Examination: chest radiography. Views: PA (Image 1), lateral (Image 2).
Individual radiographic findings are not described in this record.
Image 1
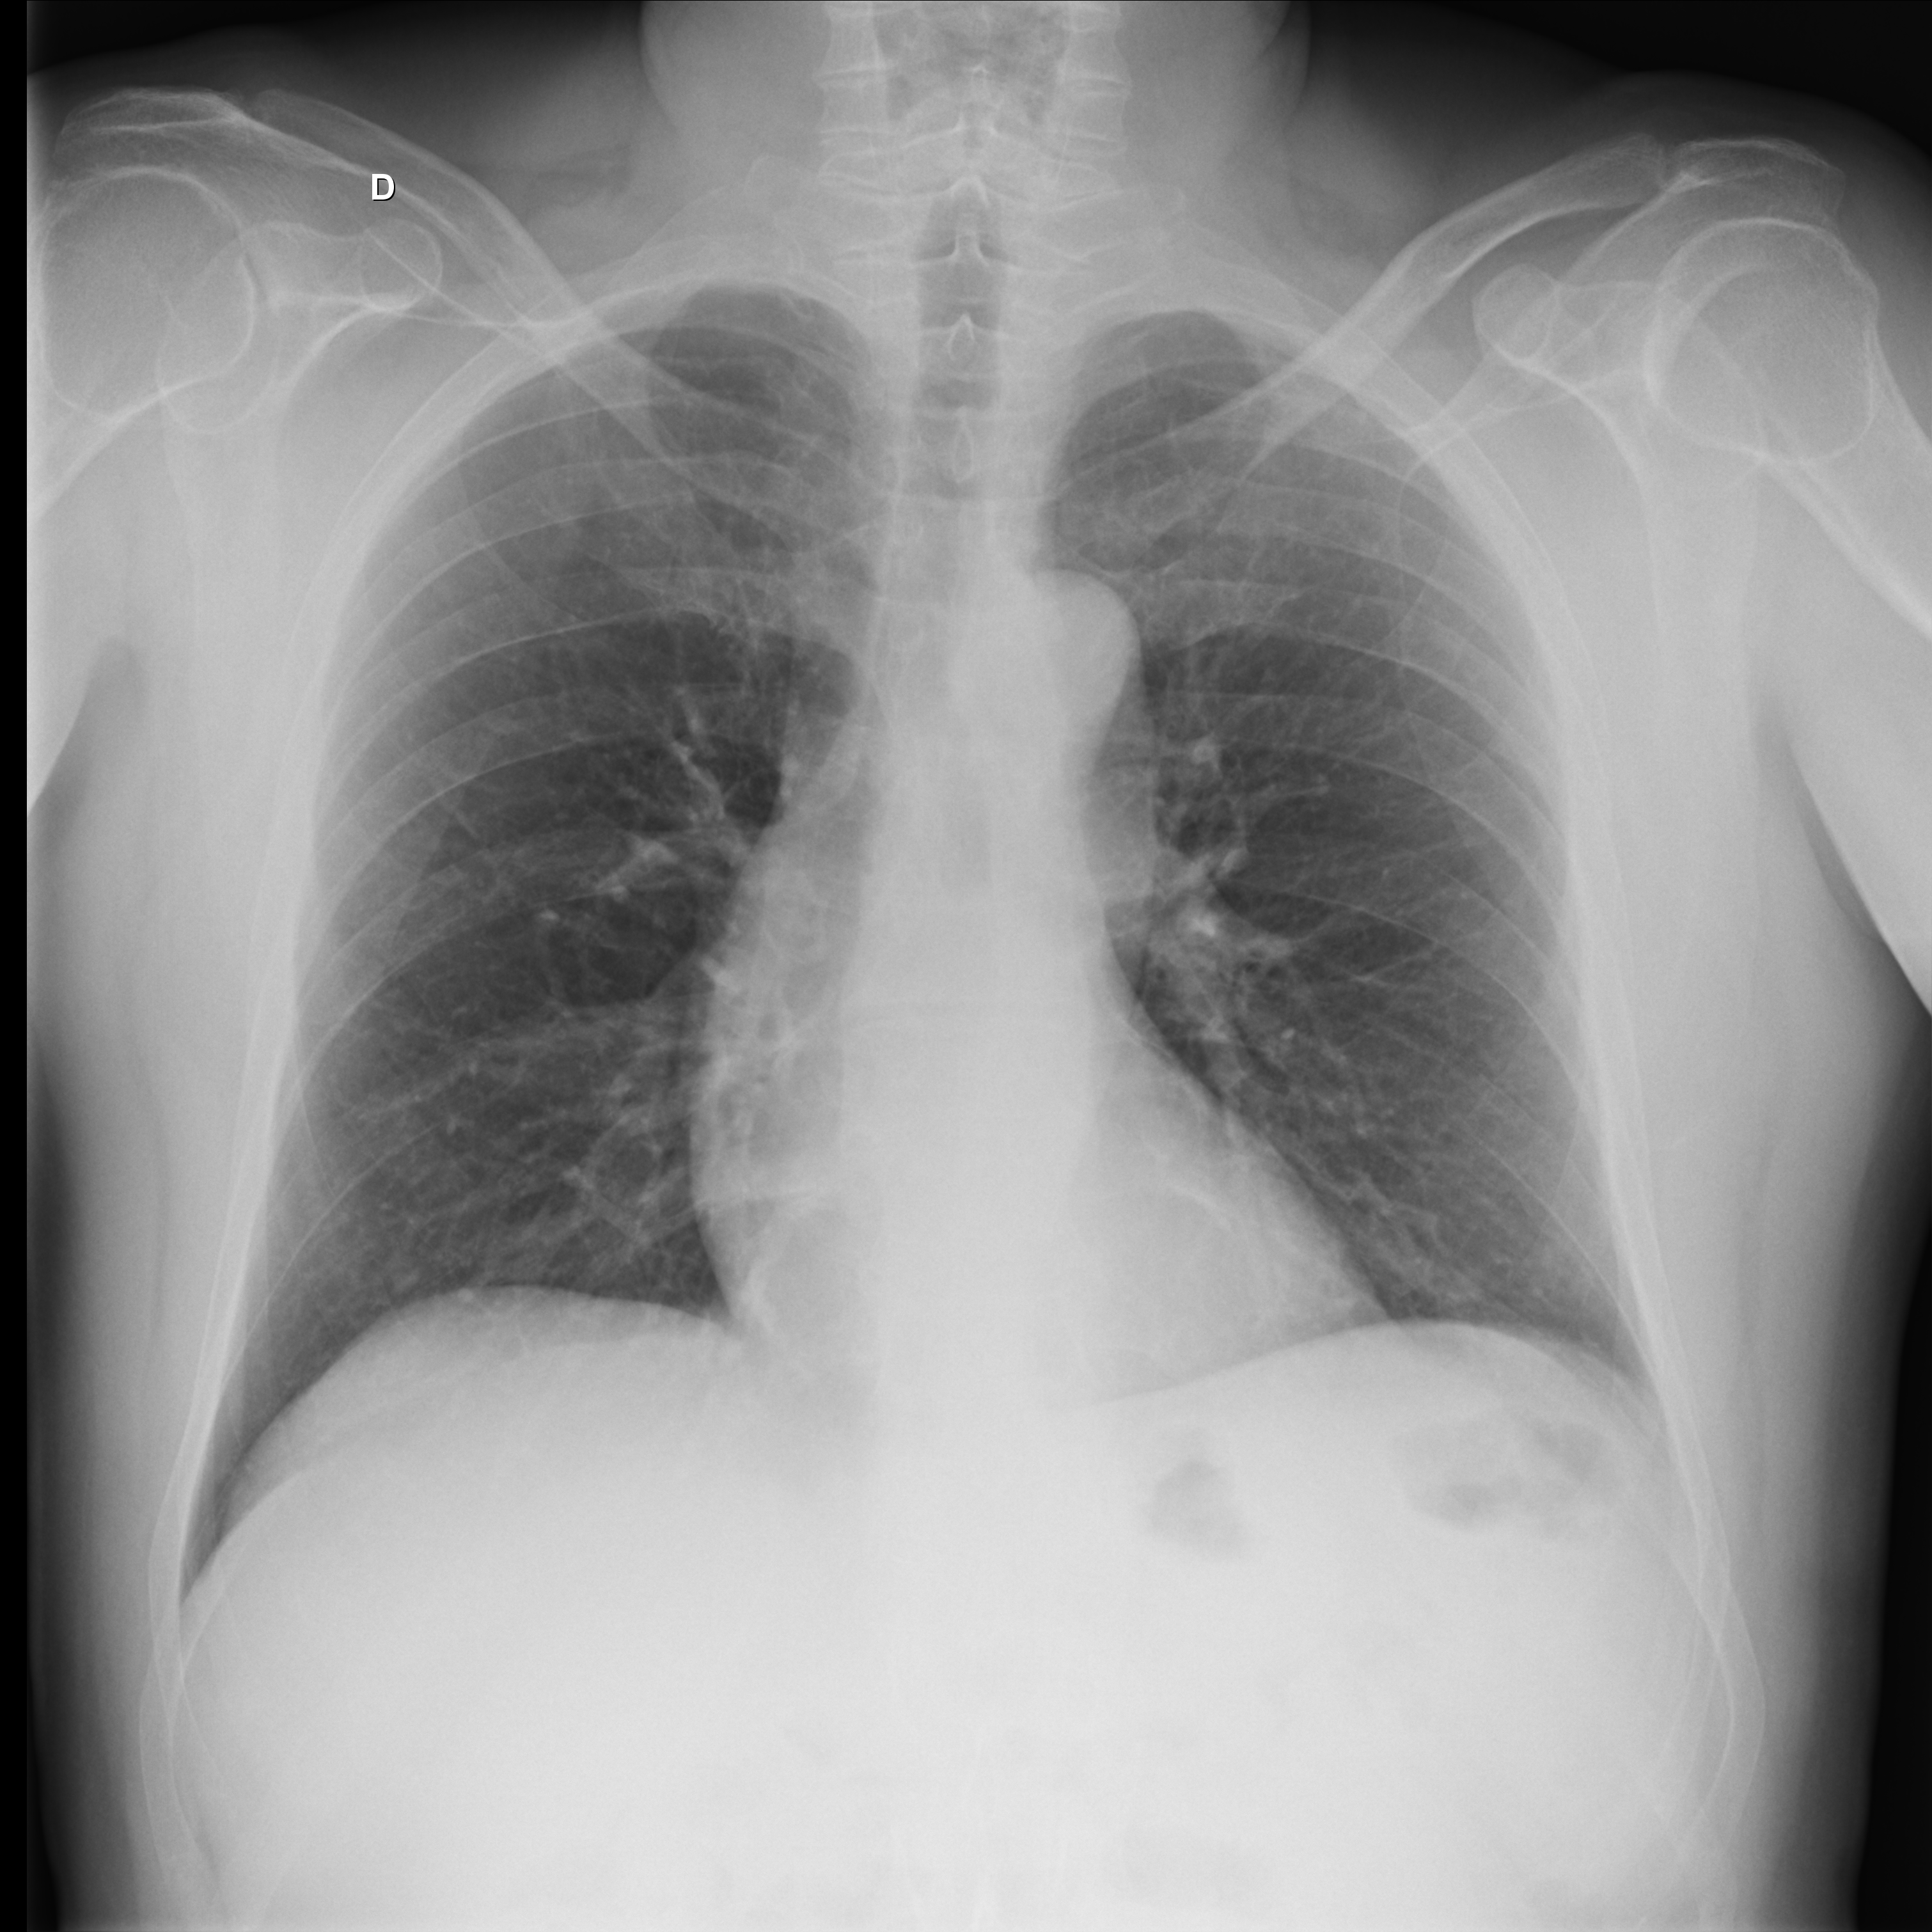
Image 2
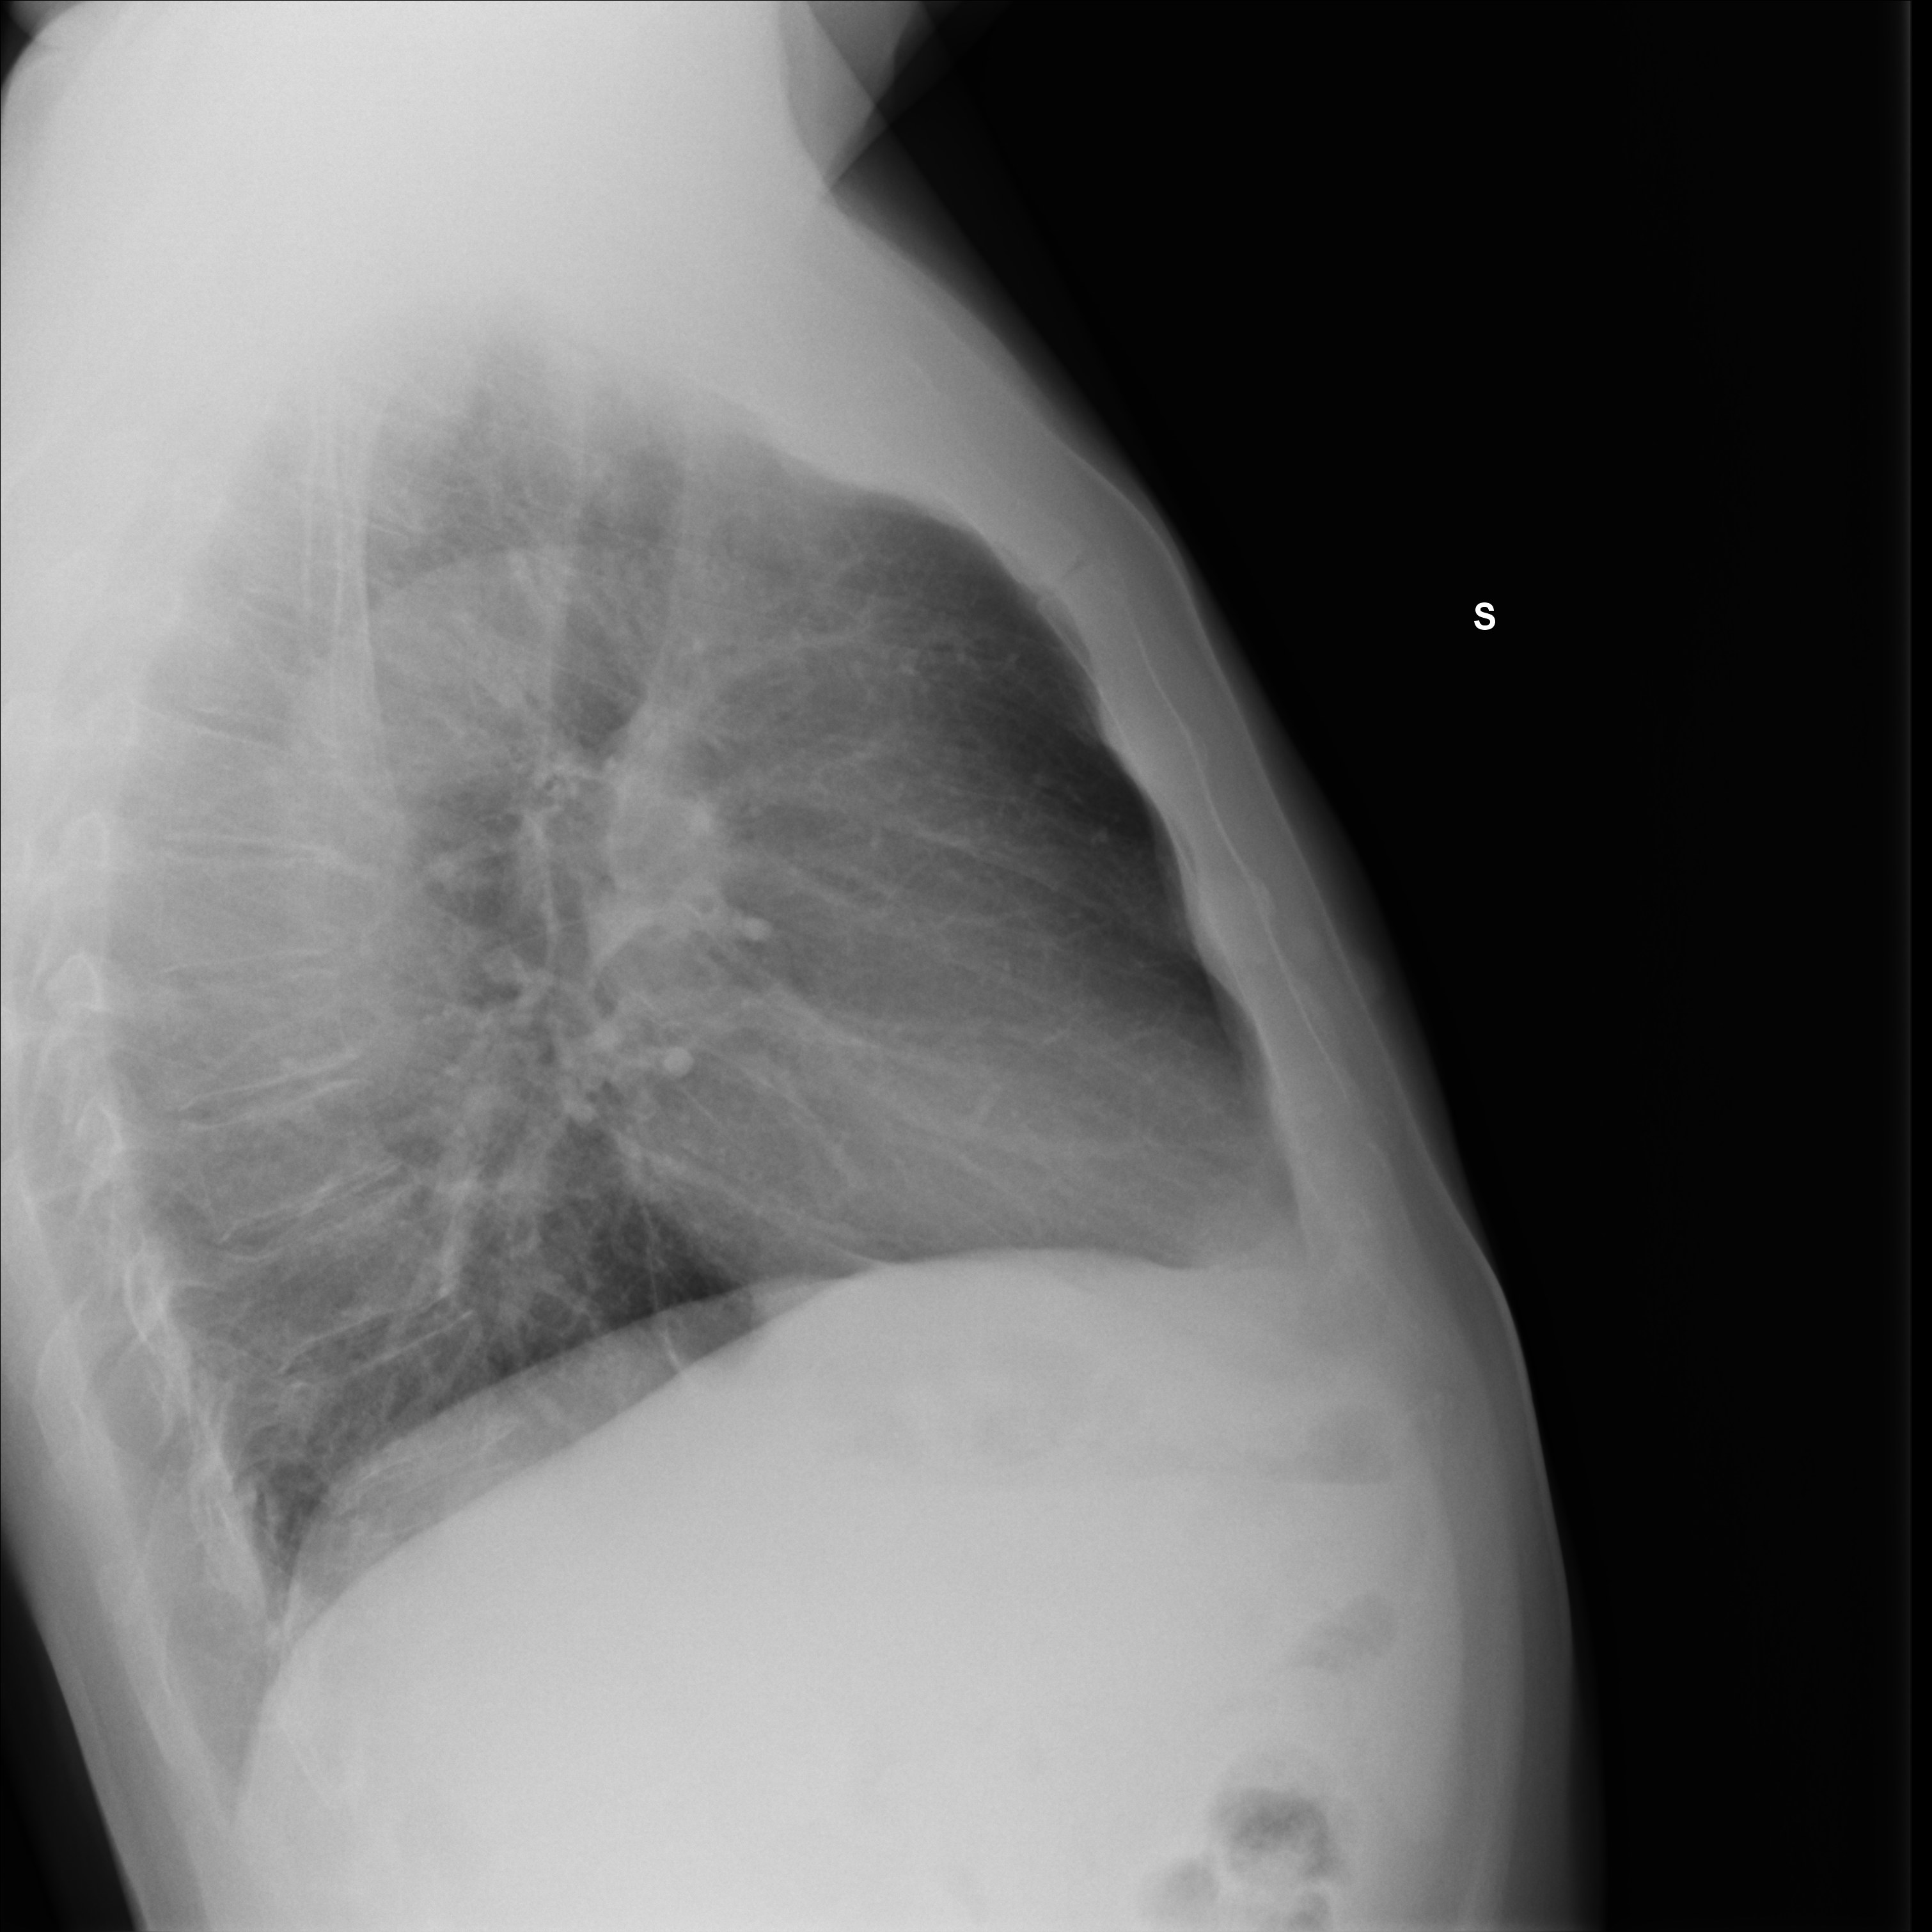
SARS-CoV-2 swab result: negative (virus not detected)
Finding label: no apparent lung pathology